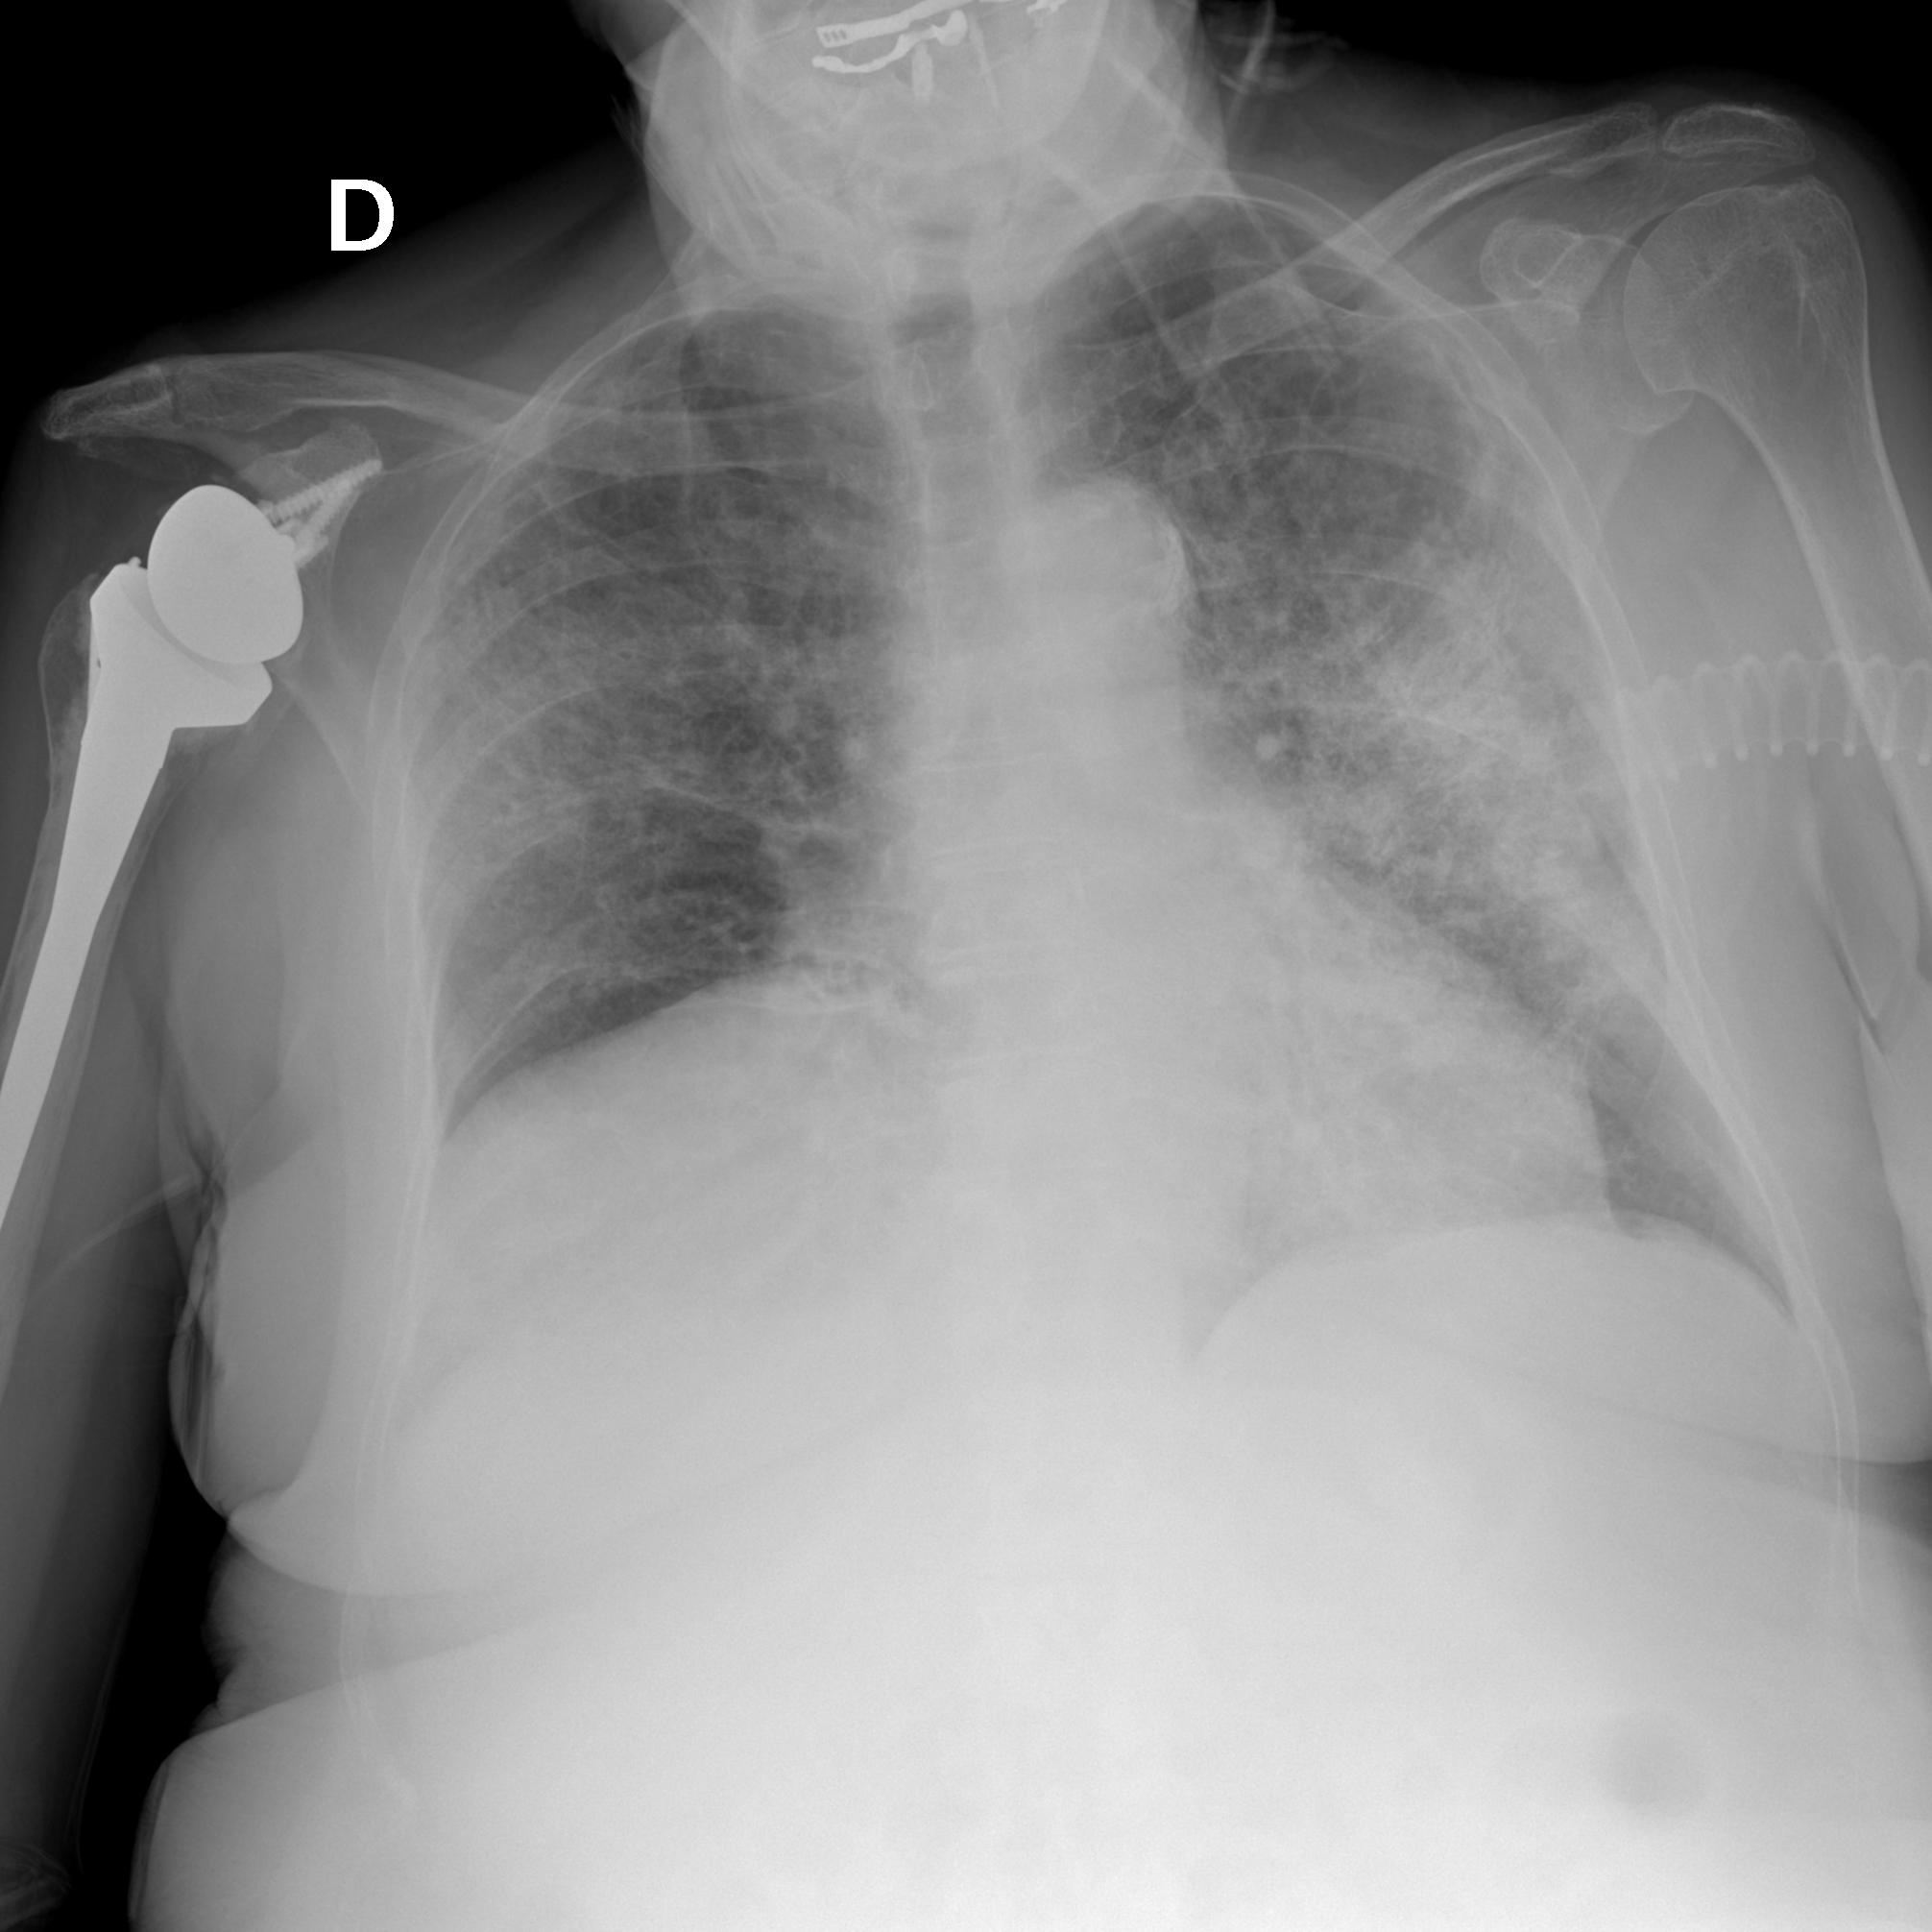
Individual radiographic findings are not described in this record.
Plain film of the chest, AP (anteroposterior) view.
A nasopharyngeal swab confirmed SARS-CoV-2 infection in this patient.